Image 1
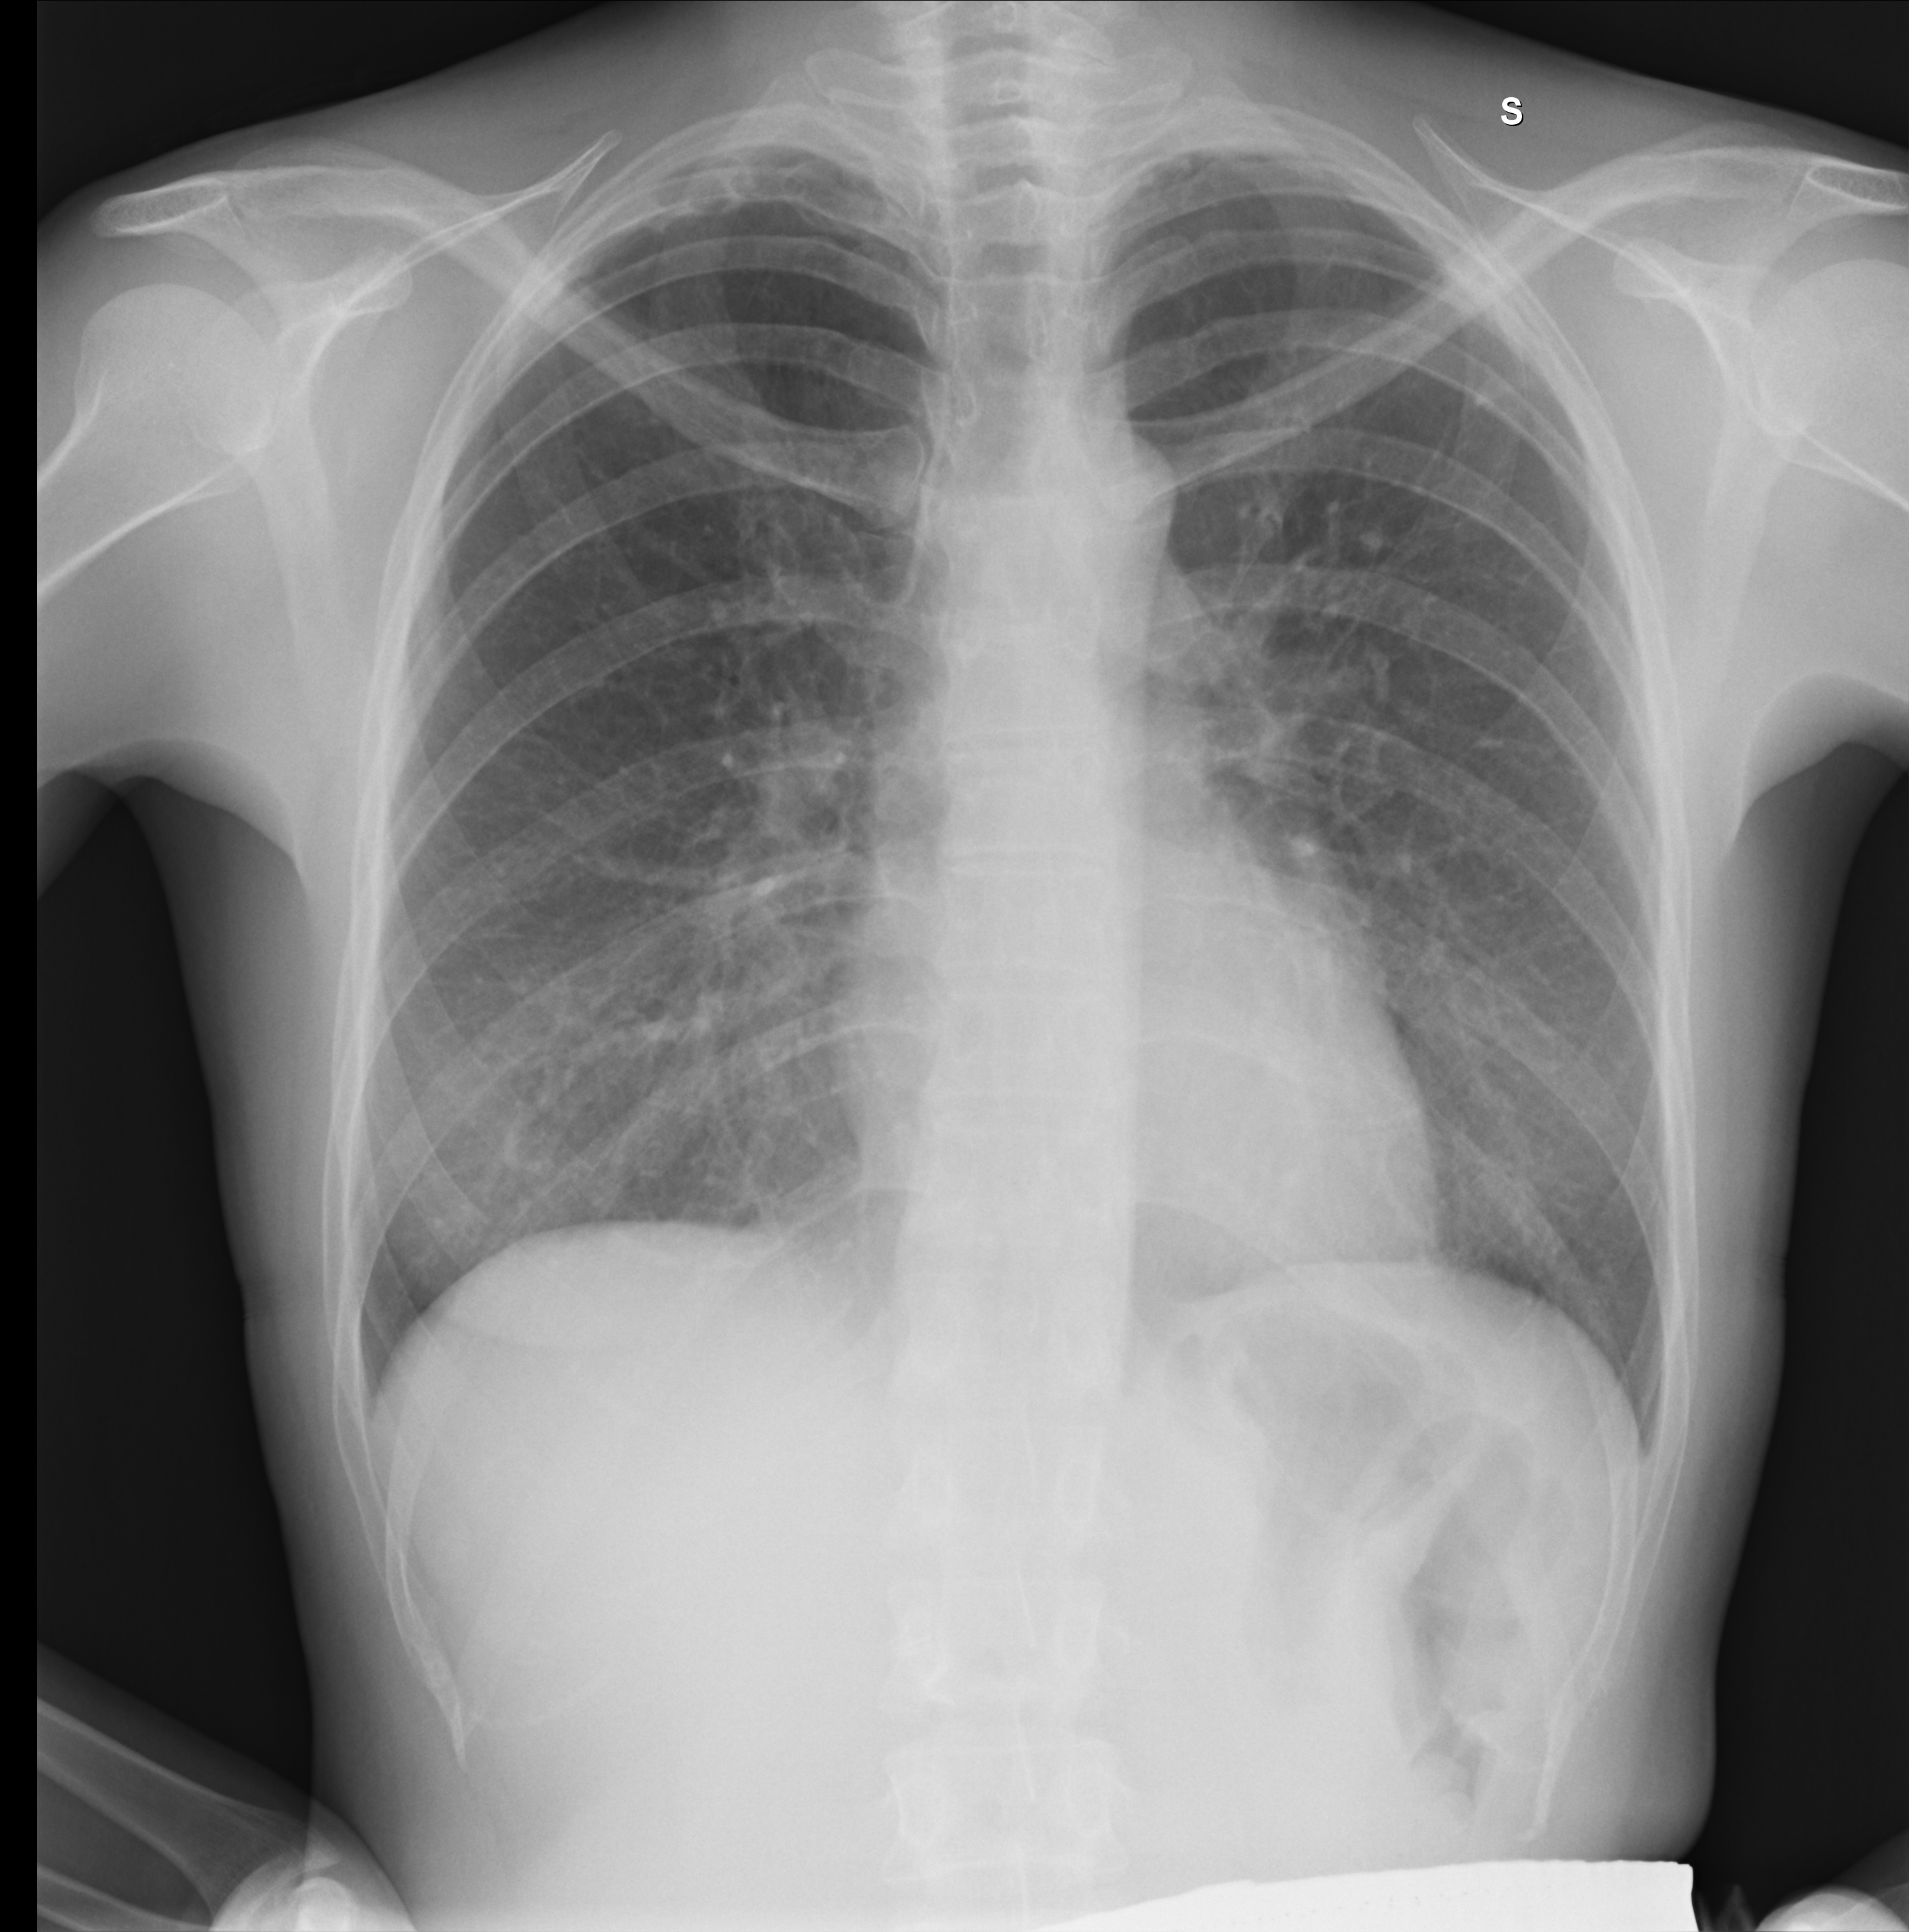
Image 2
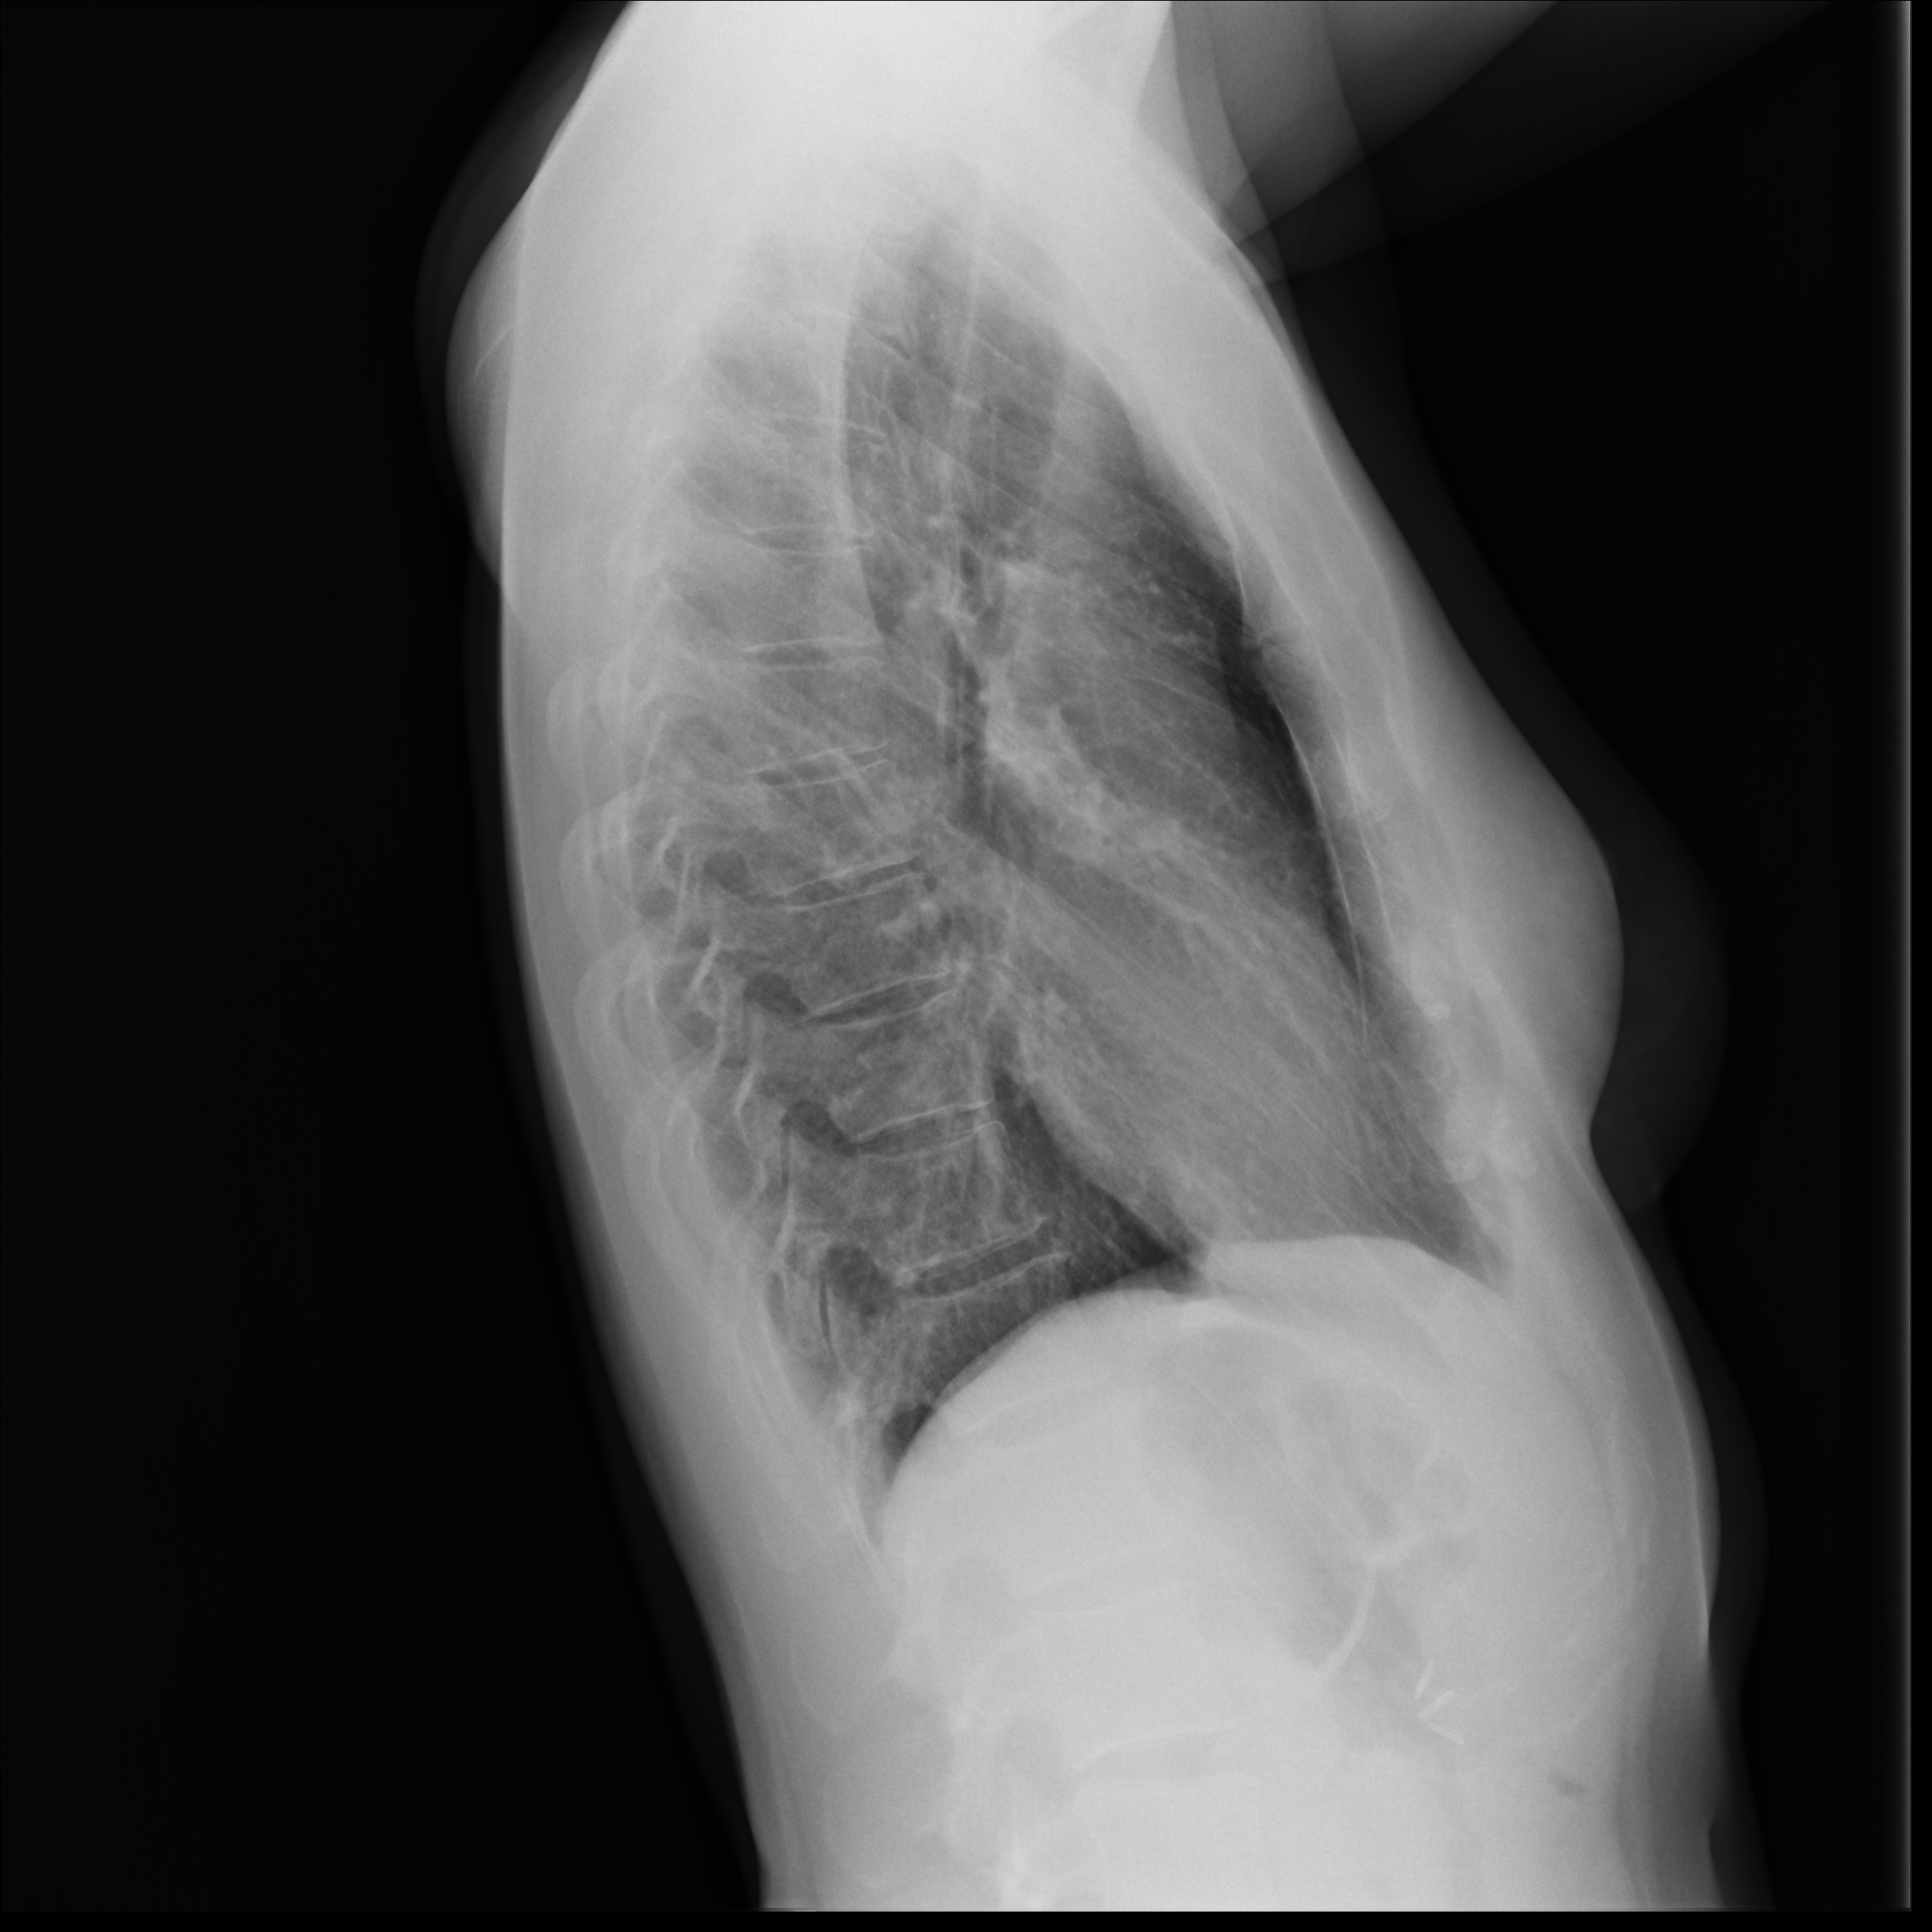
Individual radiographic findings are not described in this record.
Two chest films of the same patient: PA (Image 1), lateral (Image 2).
The patient's COVID-19 swab test came back negative.
The examination was labelled as showing no apparent lung abnormality.